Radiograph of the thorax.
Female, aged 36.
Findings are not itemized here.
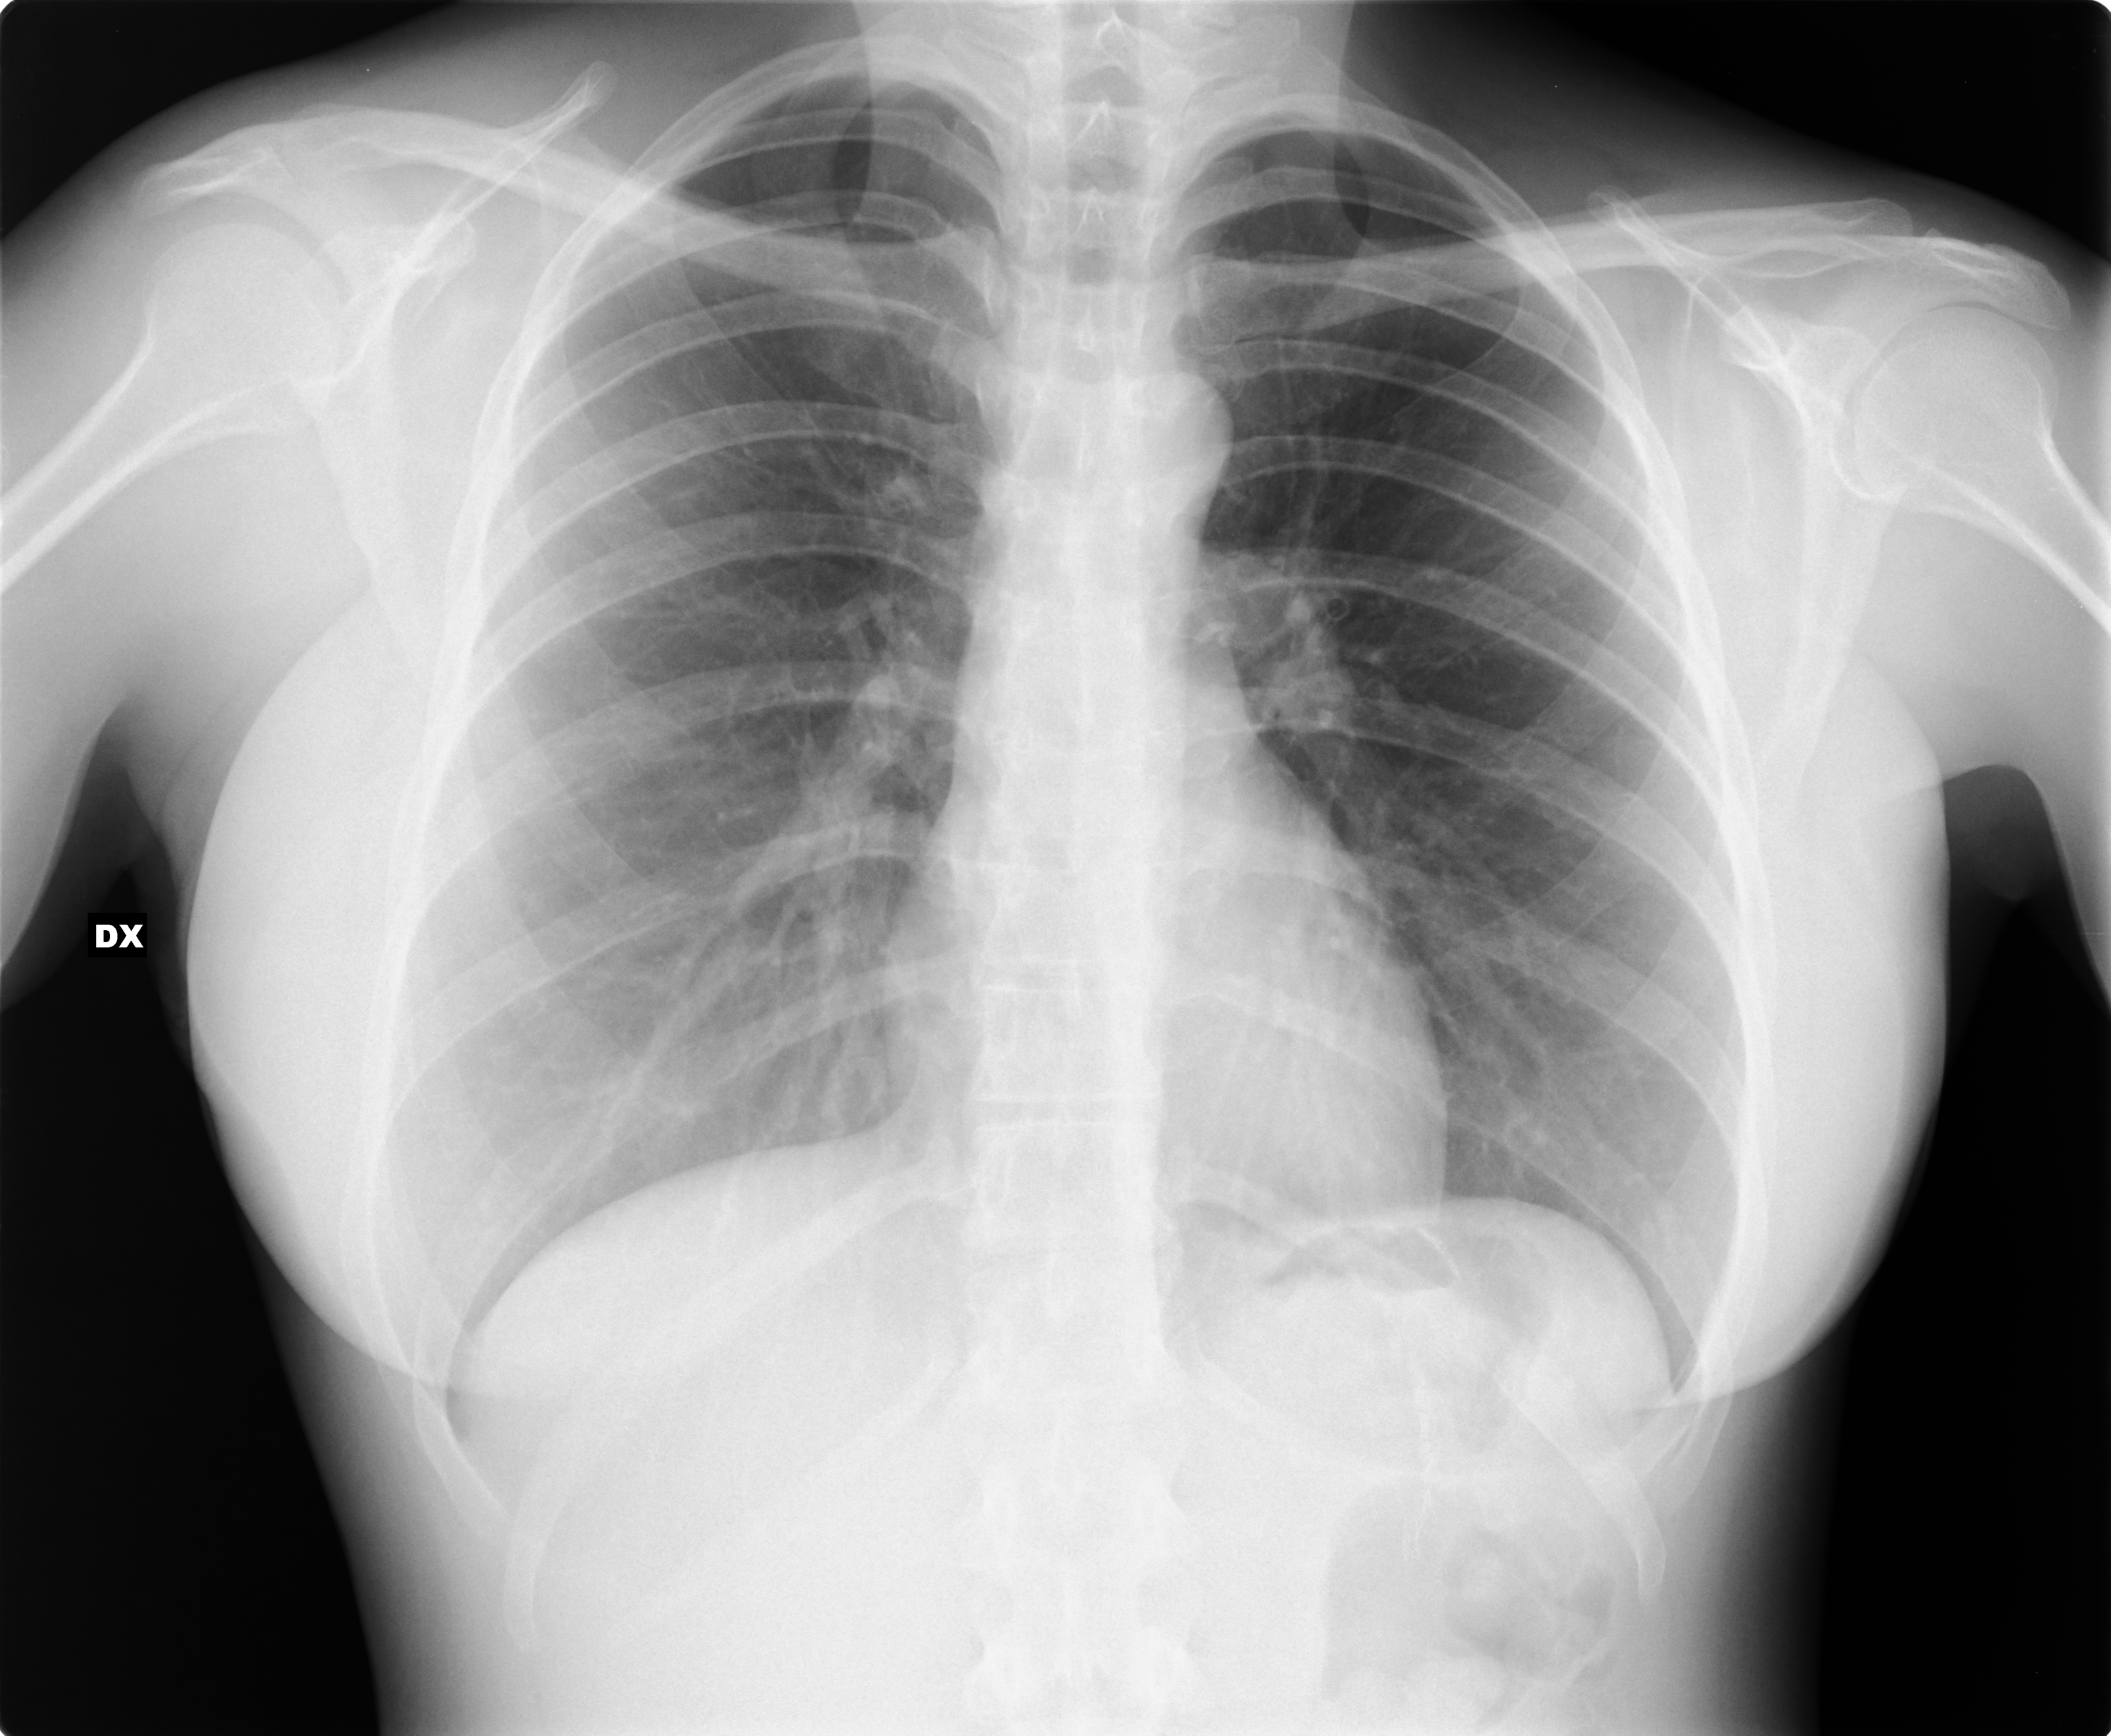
Radiologists recorded no apparent lung abnormality.
The nasopharyngeal swab was negative for SARS-CoV-2.